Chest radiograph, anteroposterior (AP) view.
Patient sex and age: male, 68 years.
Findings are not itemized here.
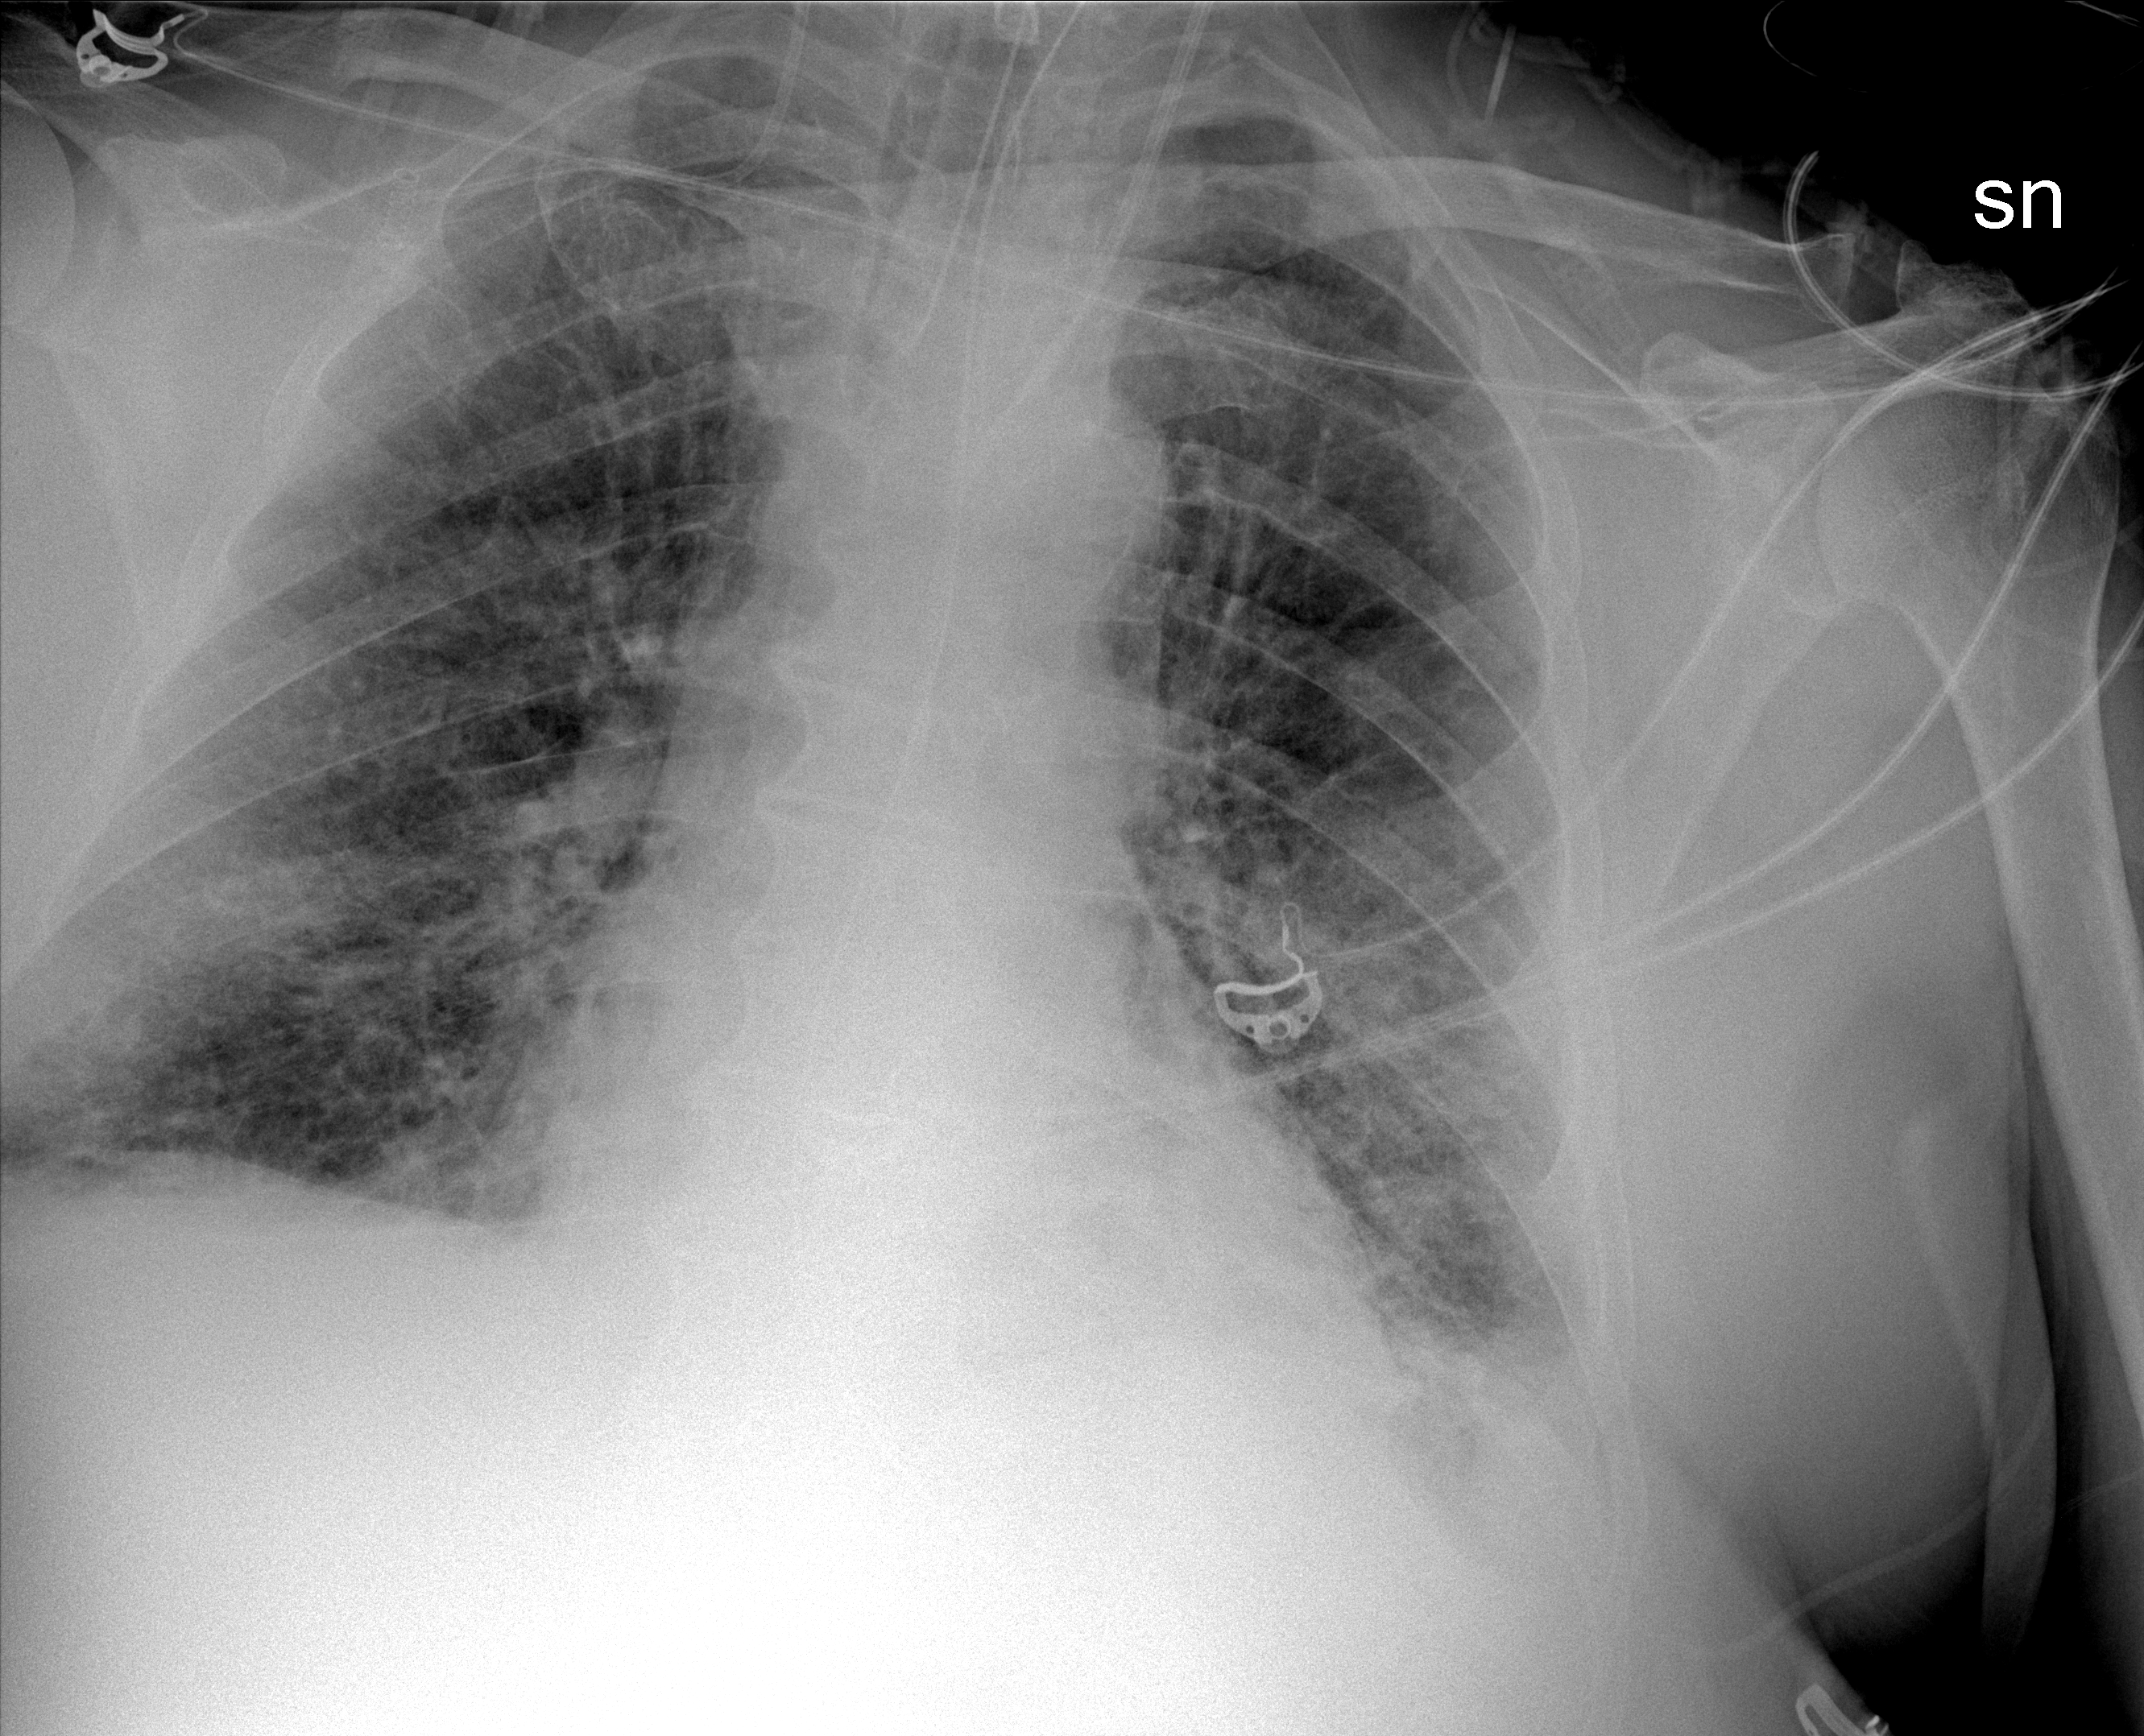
COVID-19 swab result:
Positive (virus detected).
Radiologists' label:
Abnormal (finding recorded).